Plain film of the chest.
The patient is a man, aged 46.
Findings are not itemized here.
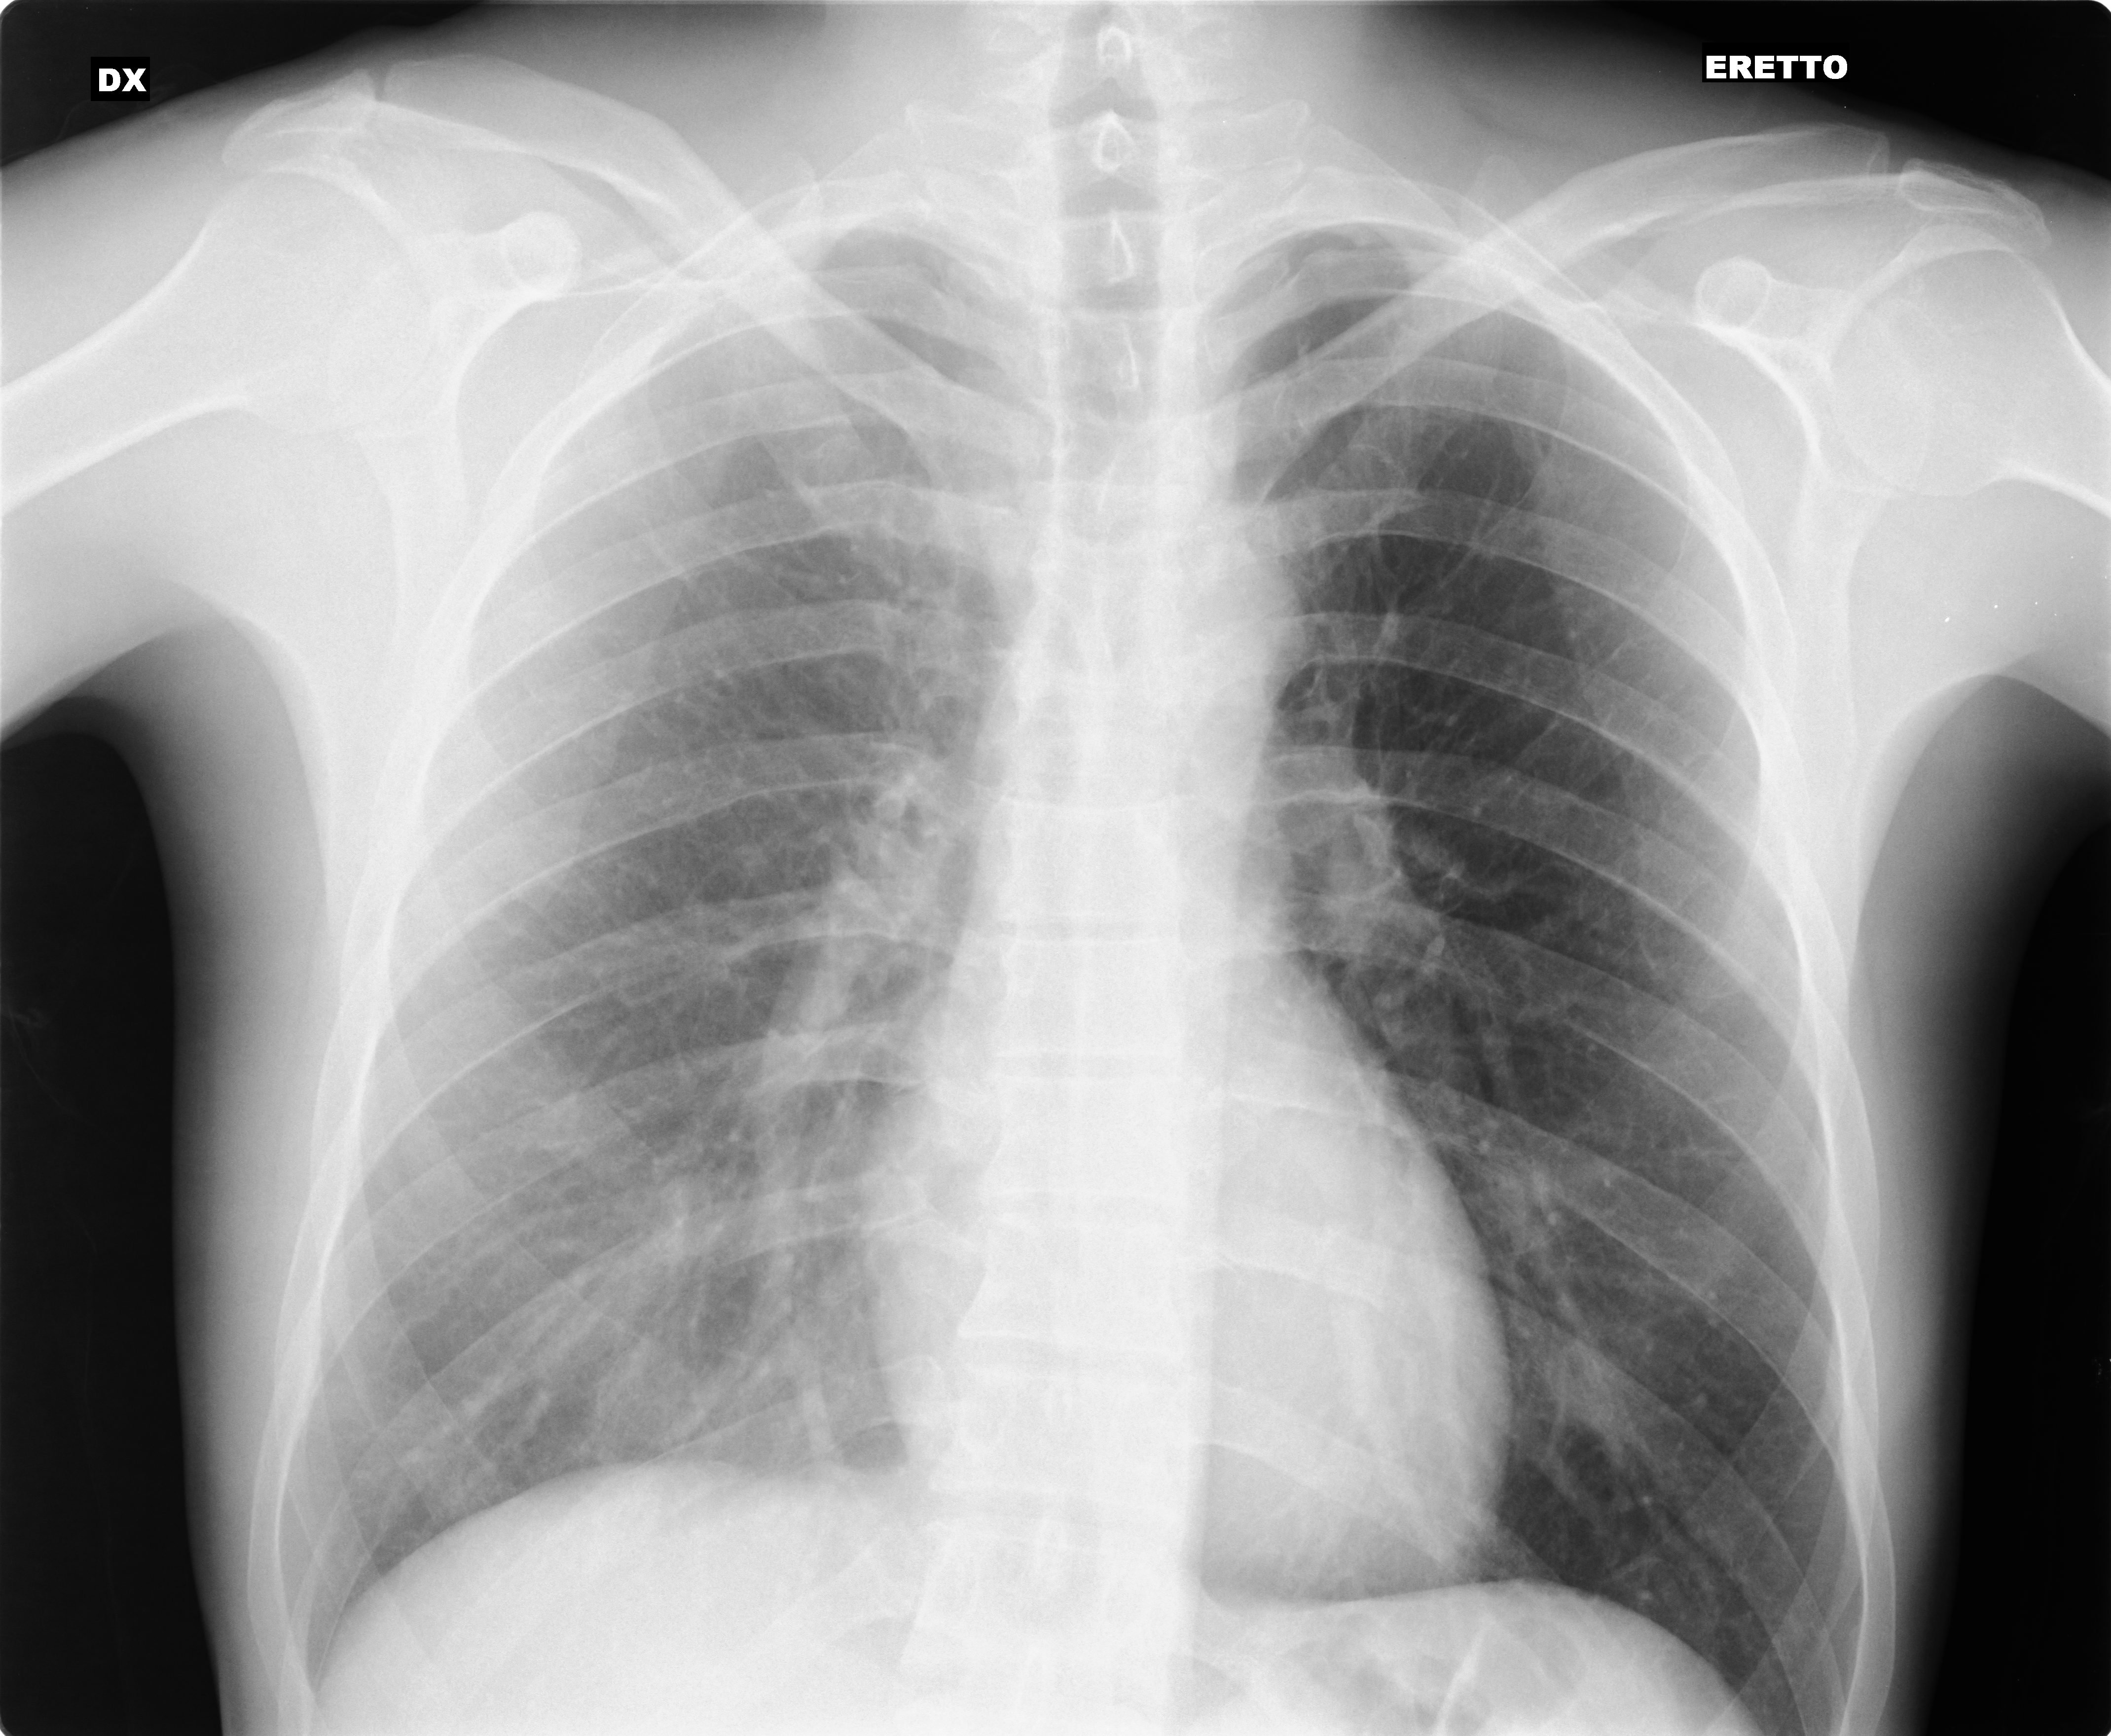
The nasopharyngeal swab was positive for SARS-CoV-2.
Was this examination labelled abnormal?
Yes. The examination was labelled abnormal by radiologists.